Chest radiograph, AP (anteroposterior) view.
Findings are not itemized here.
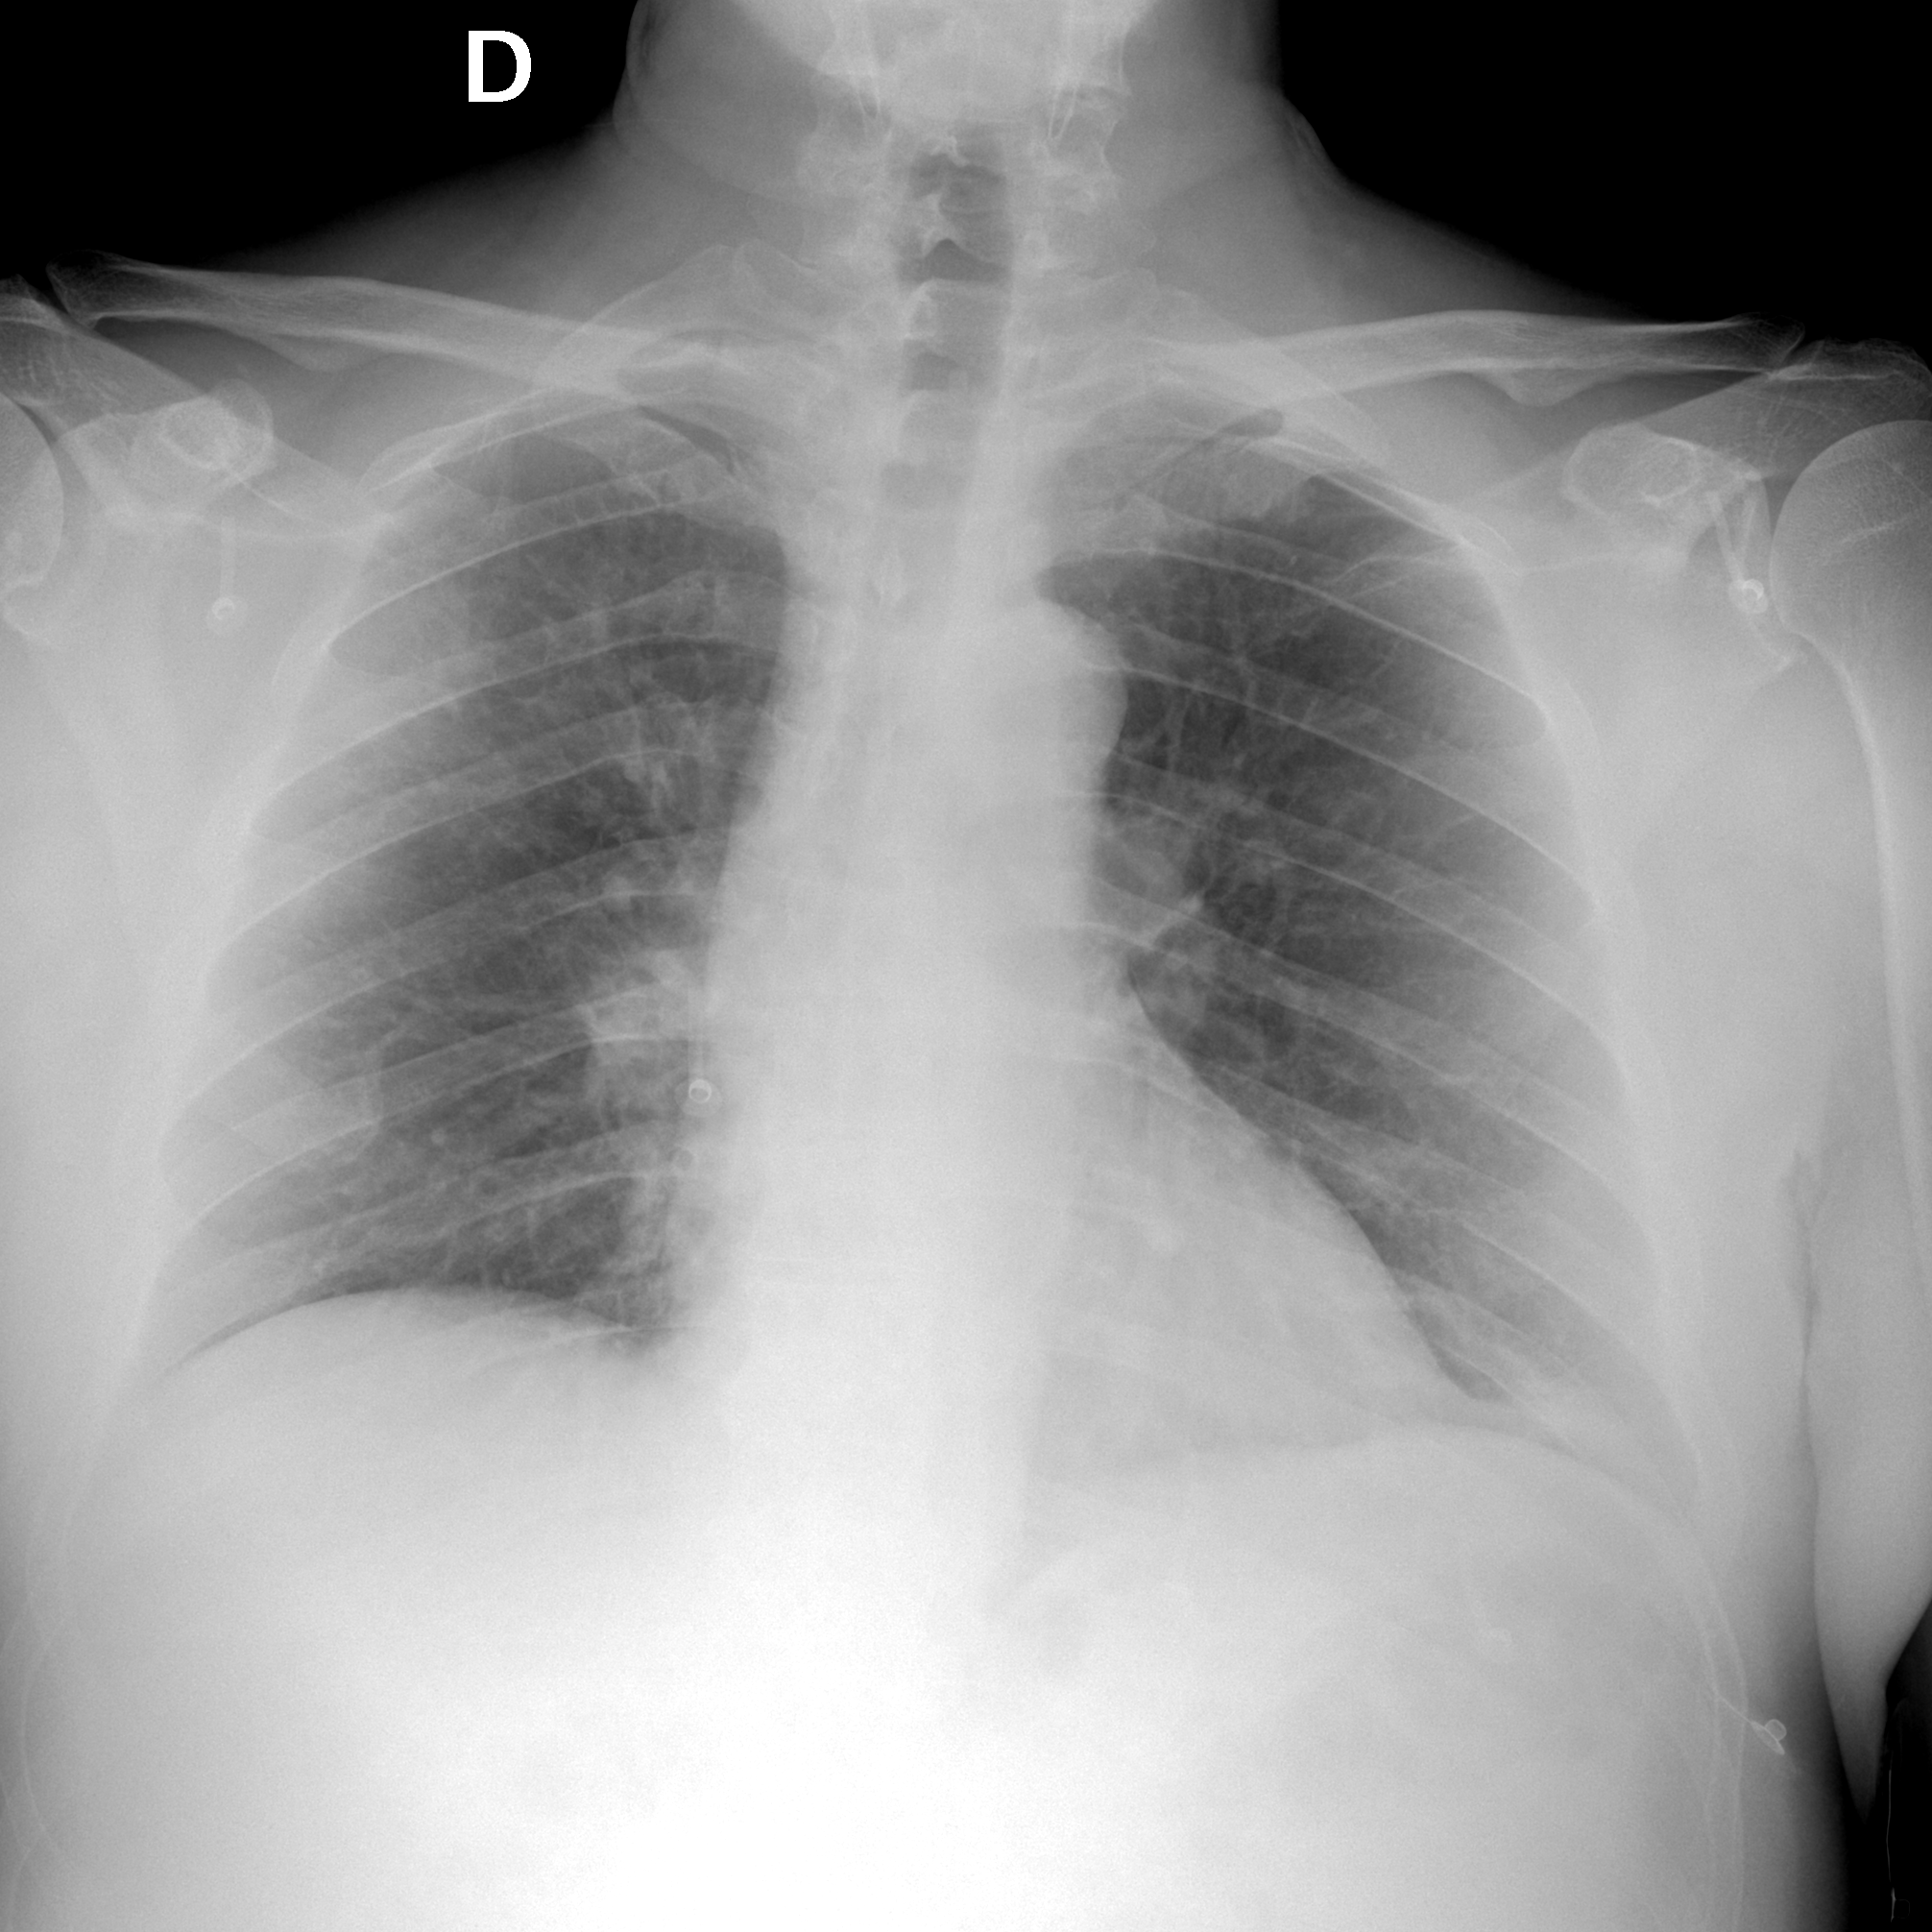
COVID-19 swab: positive (virus detected)